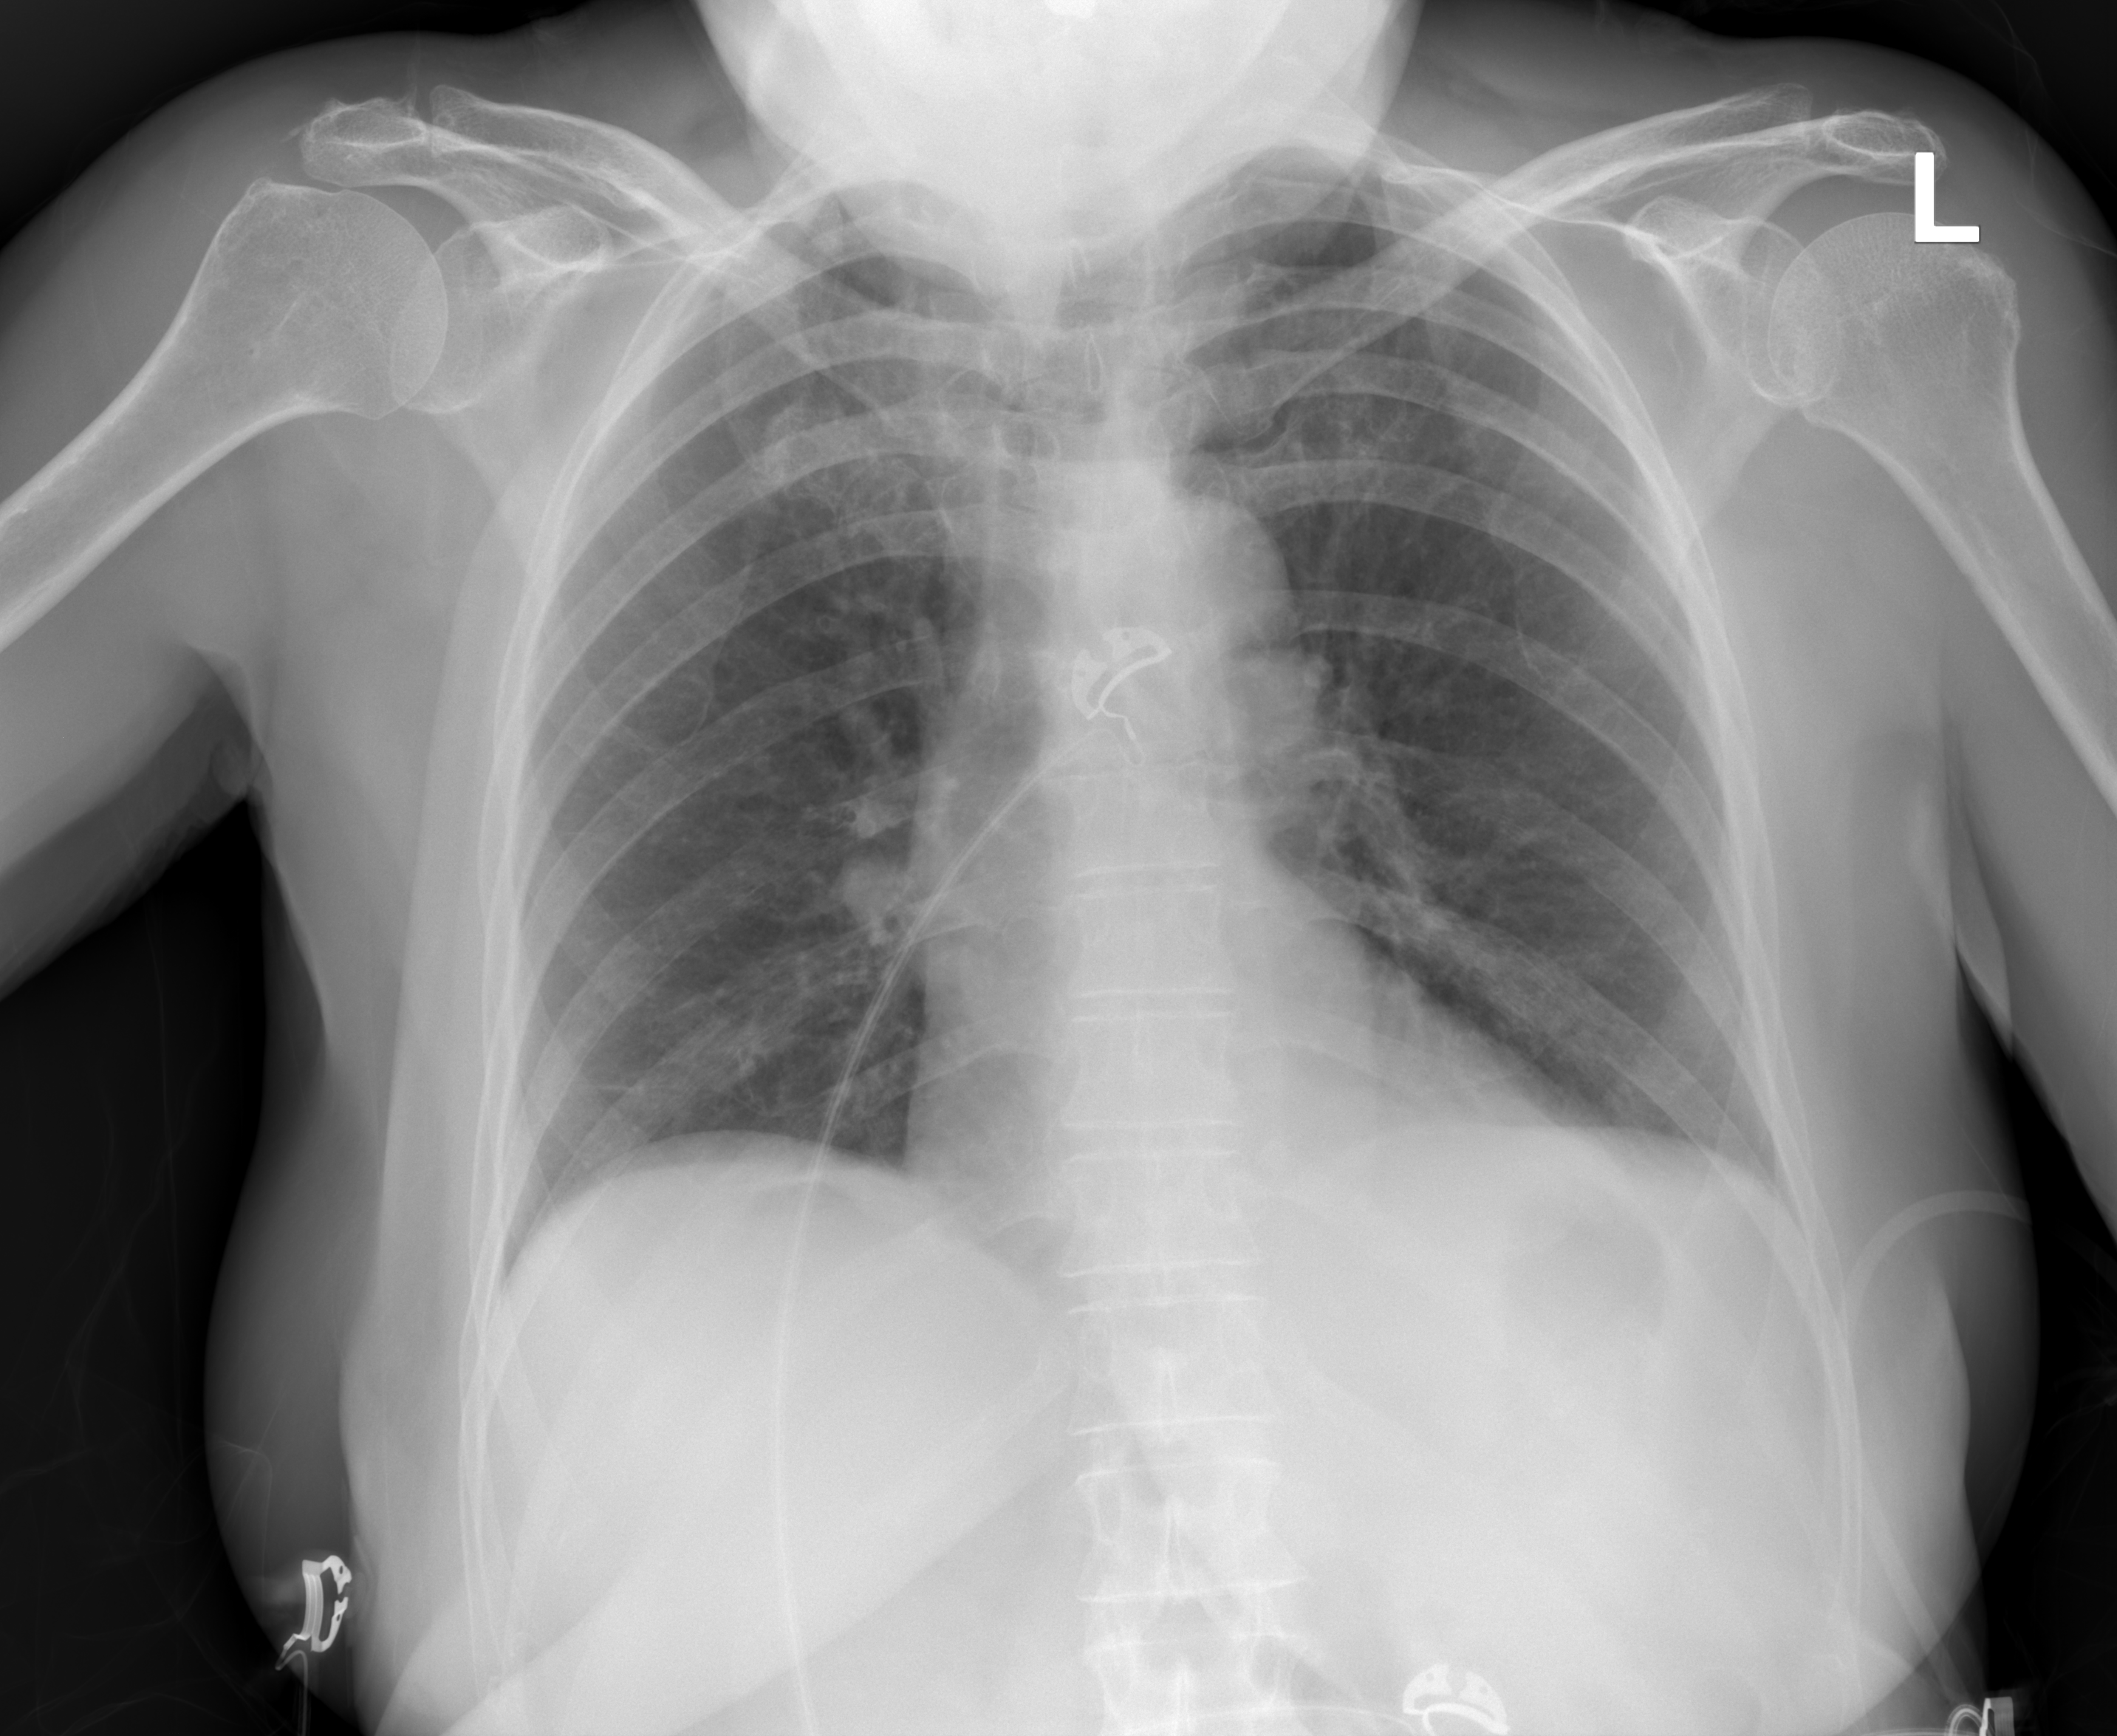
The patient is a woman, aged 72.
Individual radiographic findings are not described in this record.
Chest radiograph, AP (anteroposterior) view.
Laboratory testing of a nasopharyngeal swab was positive for SARS-CoV-2.
The examination was labelled as showing no apparent lung abnormality.